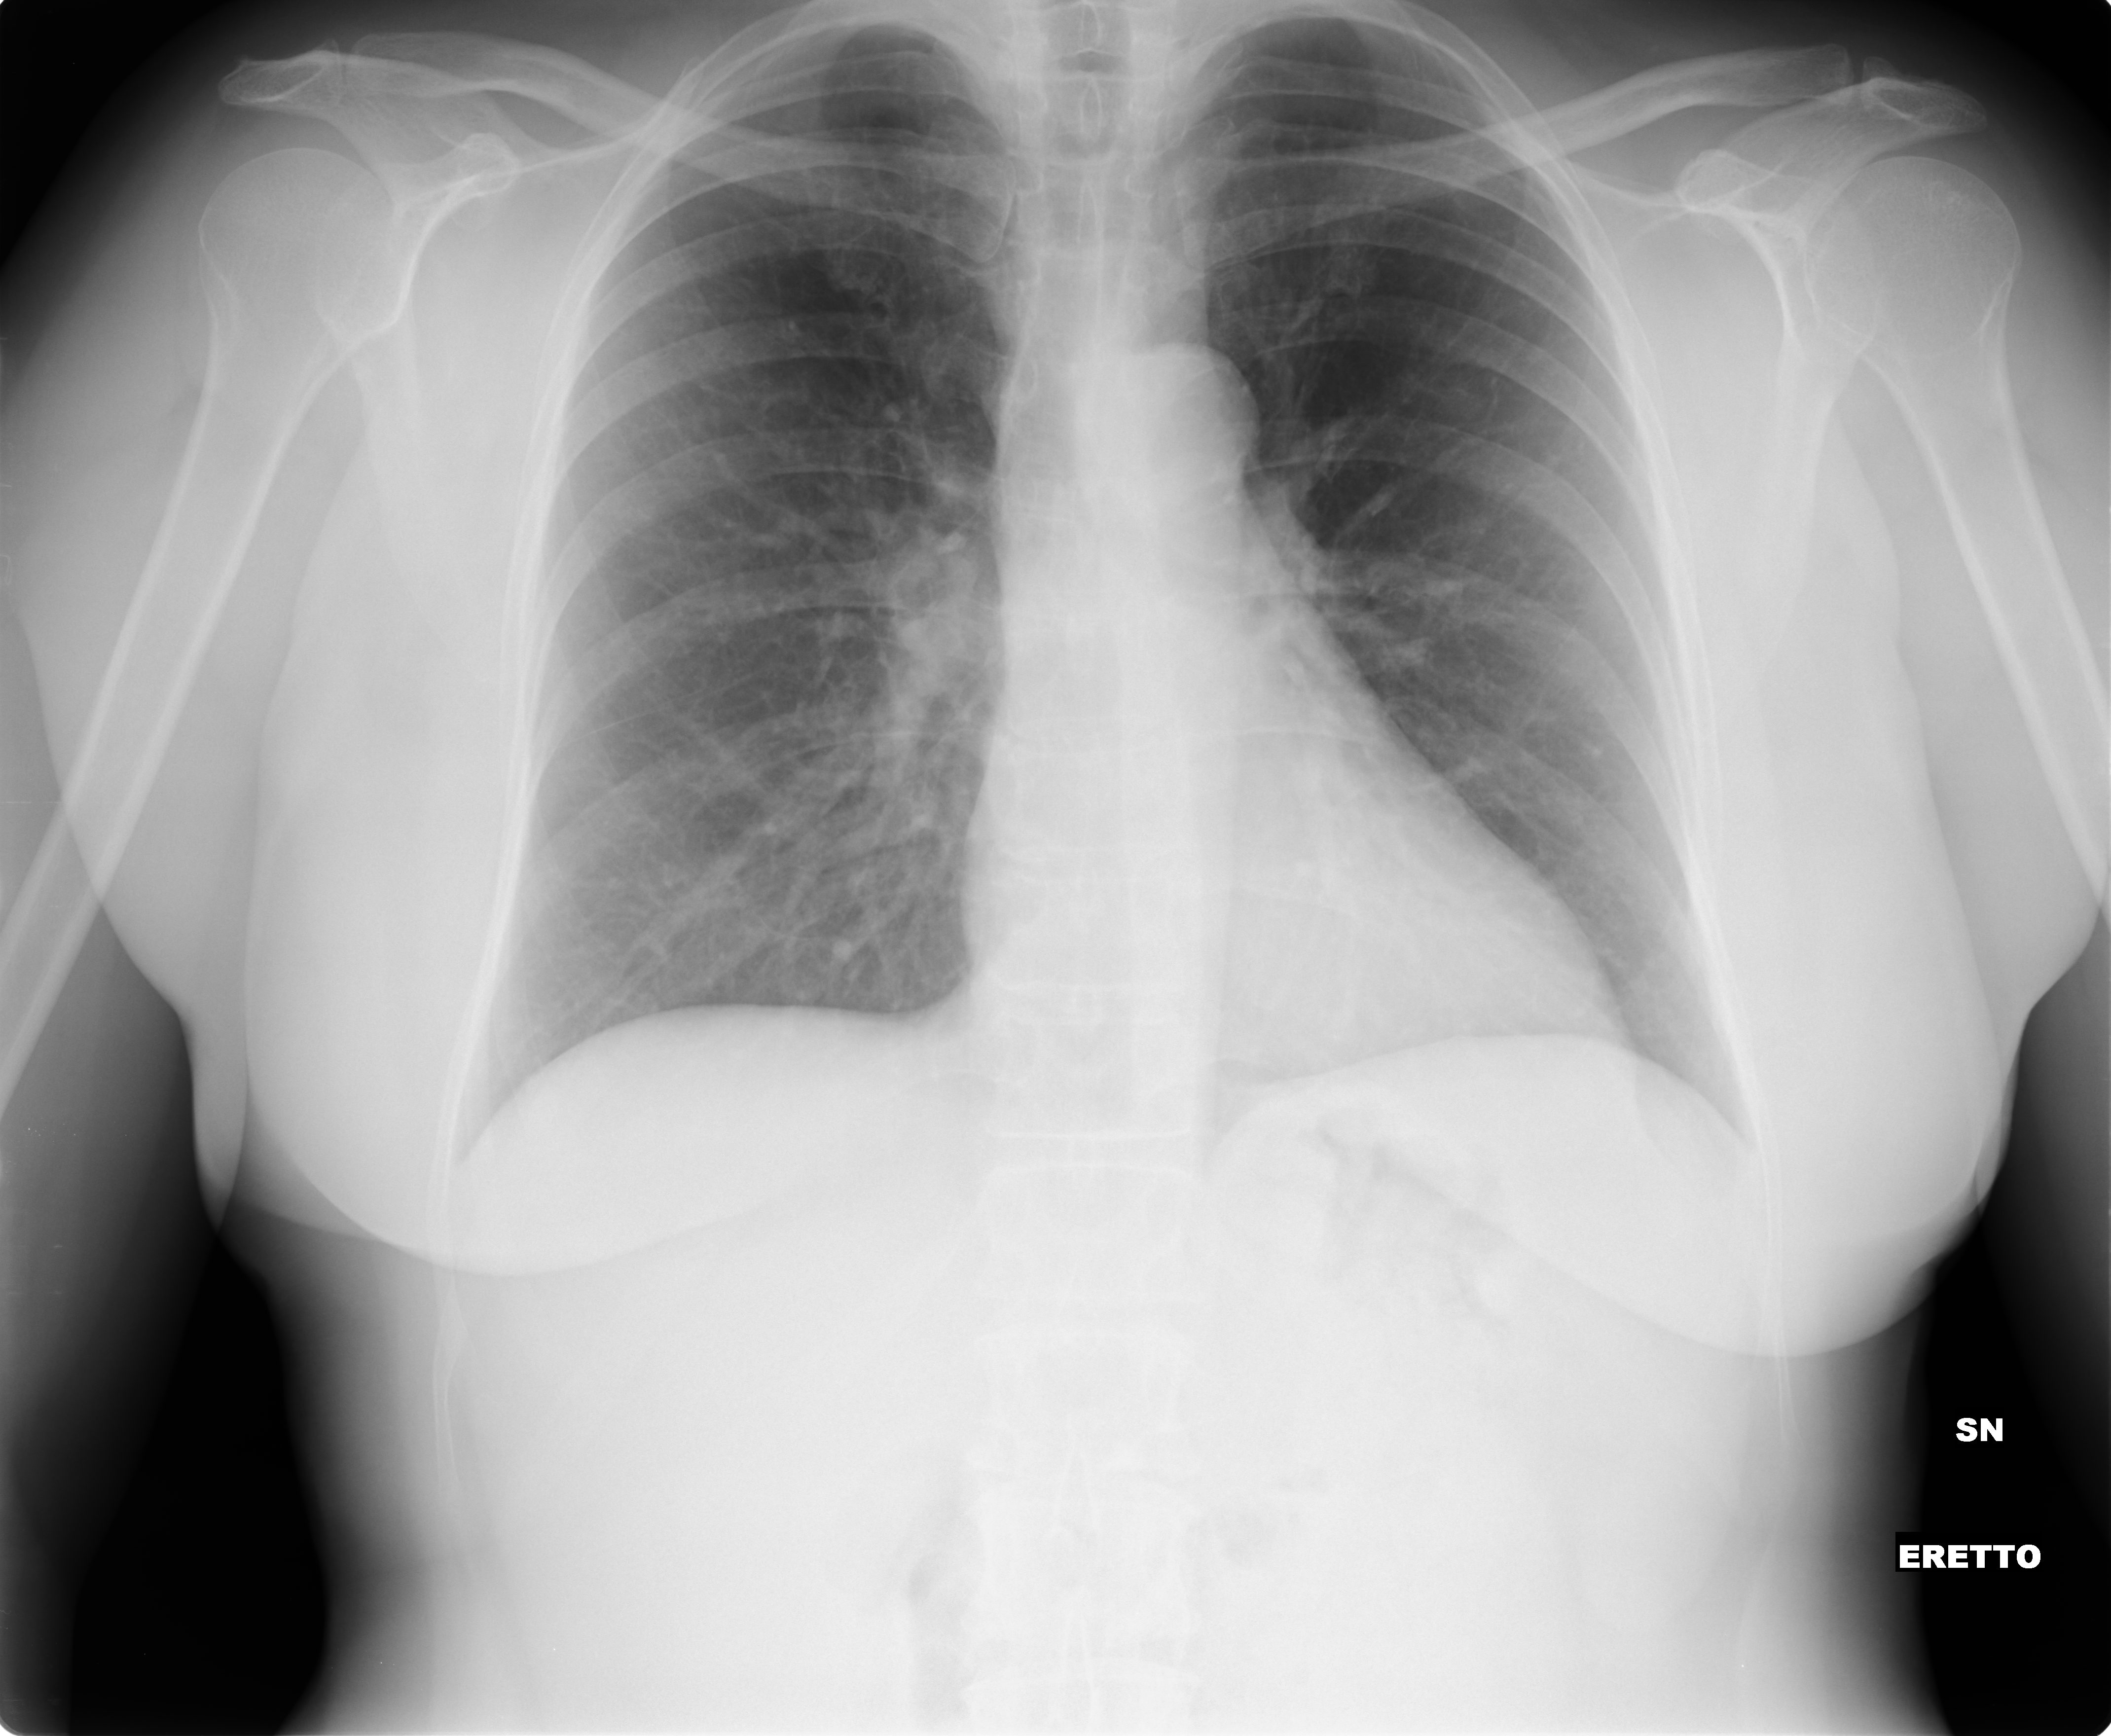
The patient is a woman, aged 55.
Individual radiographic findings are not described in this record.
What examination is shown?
Radiograph of the thorax.
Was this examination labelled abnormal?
No. Review by radiologists found no apparent lung pathology.
The nasopharyngeal swab was positive for SARS-CoV-2.